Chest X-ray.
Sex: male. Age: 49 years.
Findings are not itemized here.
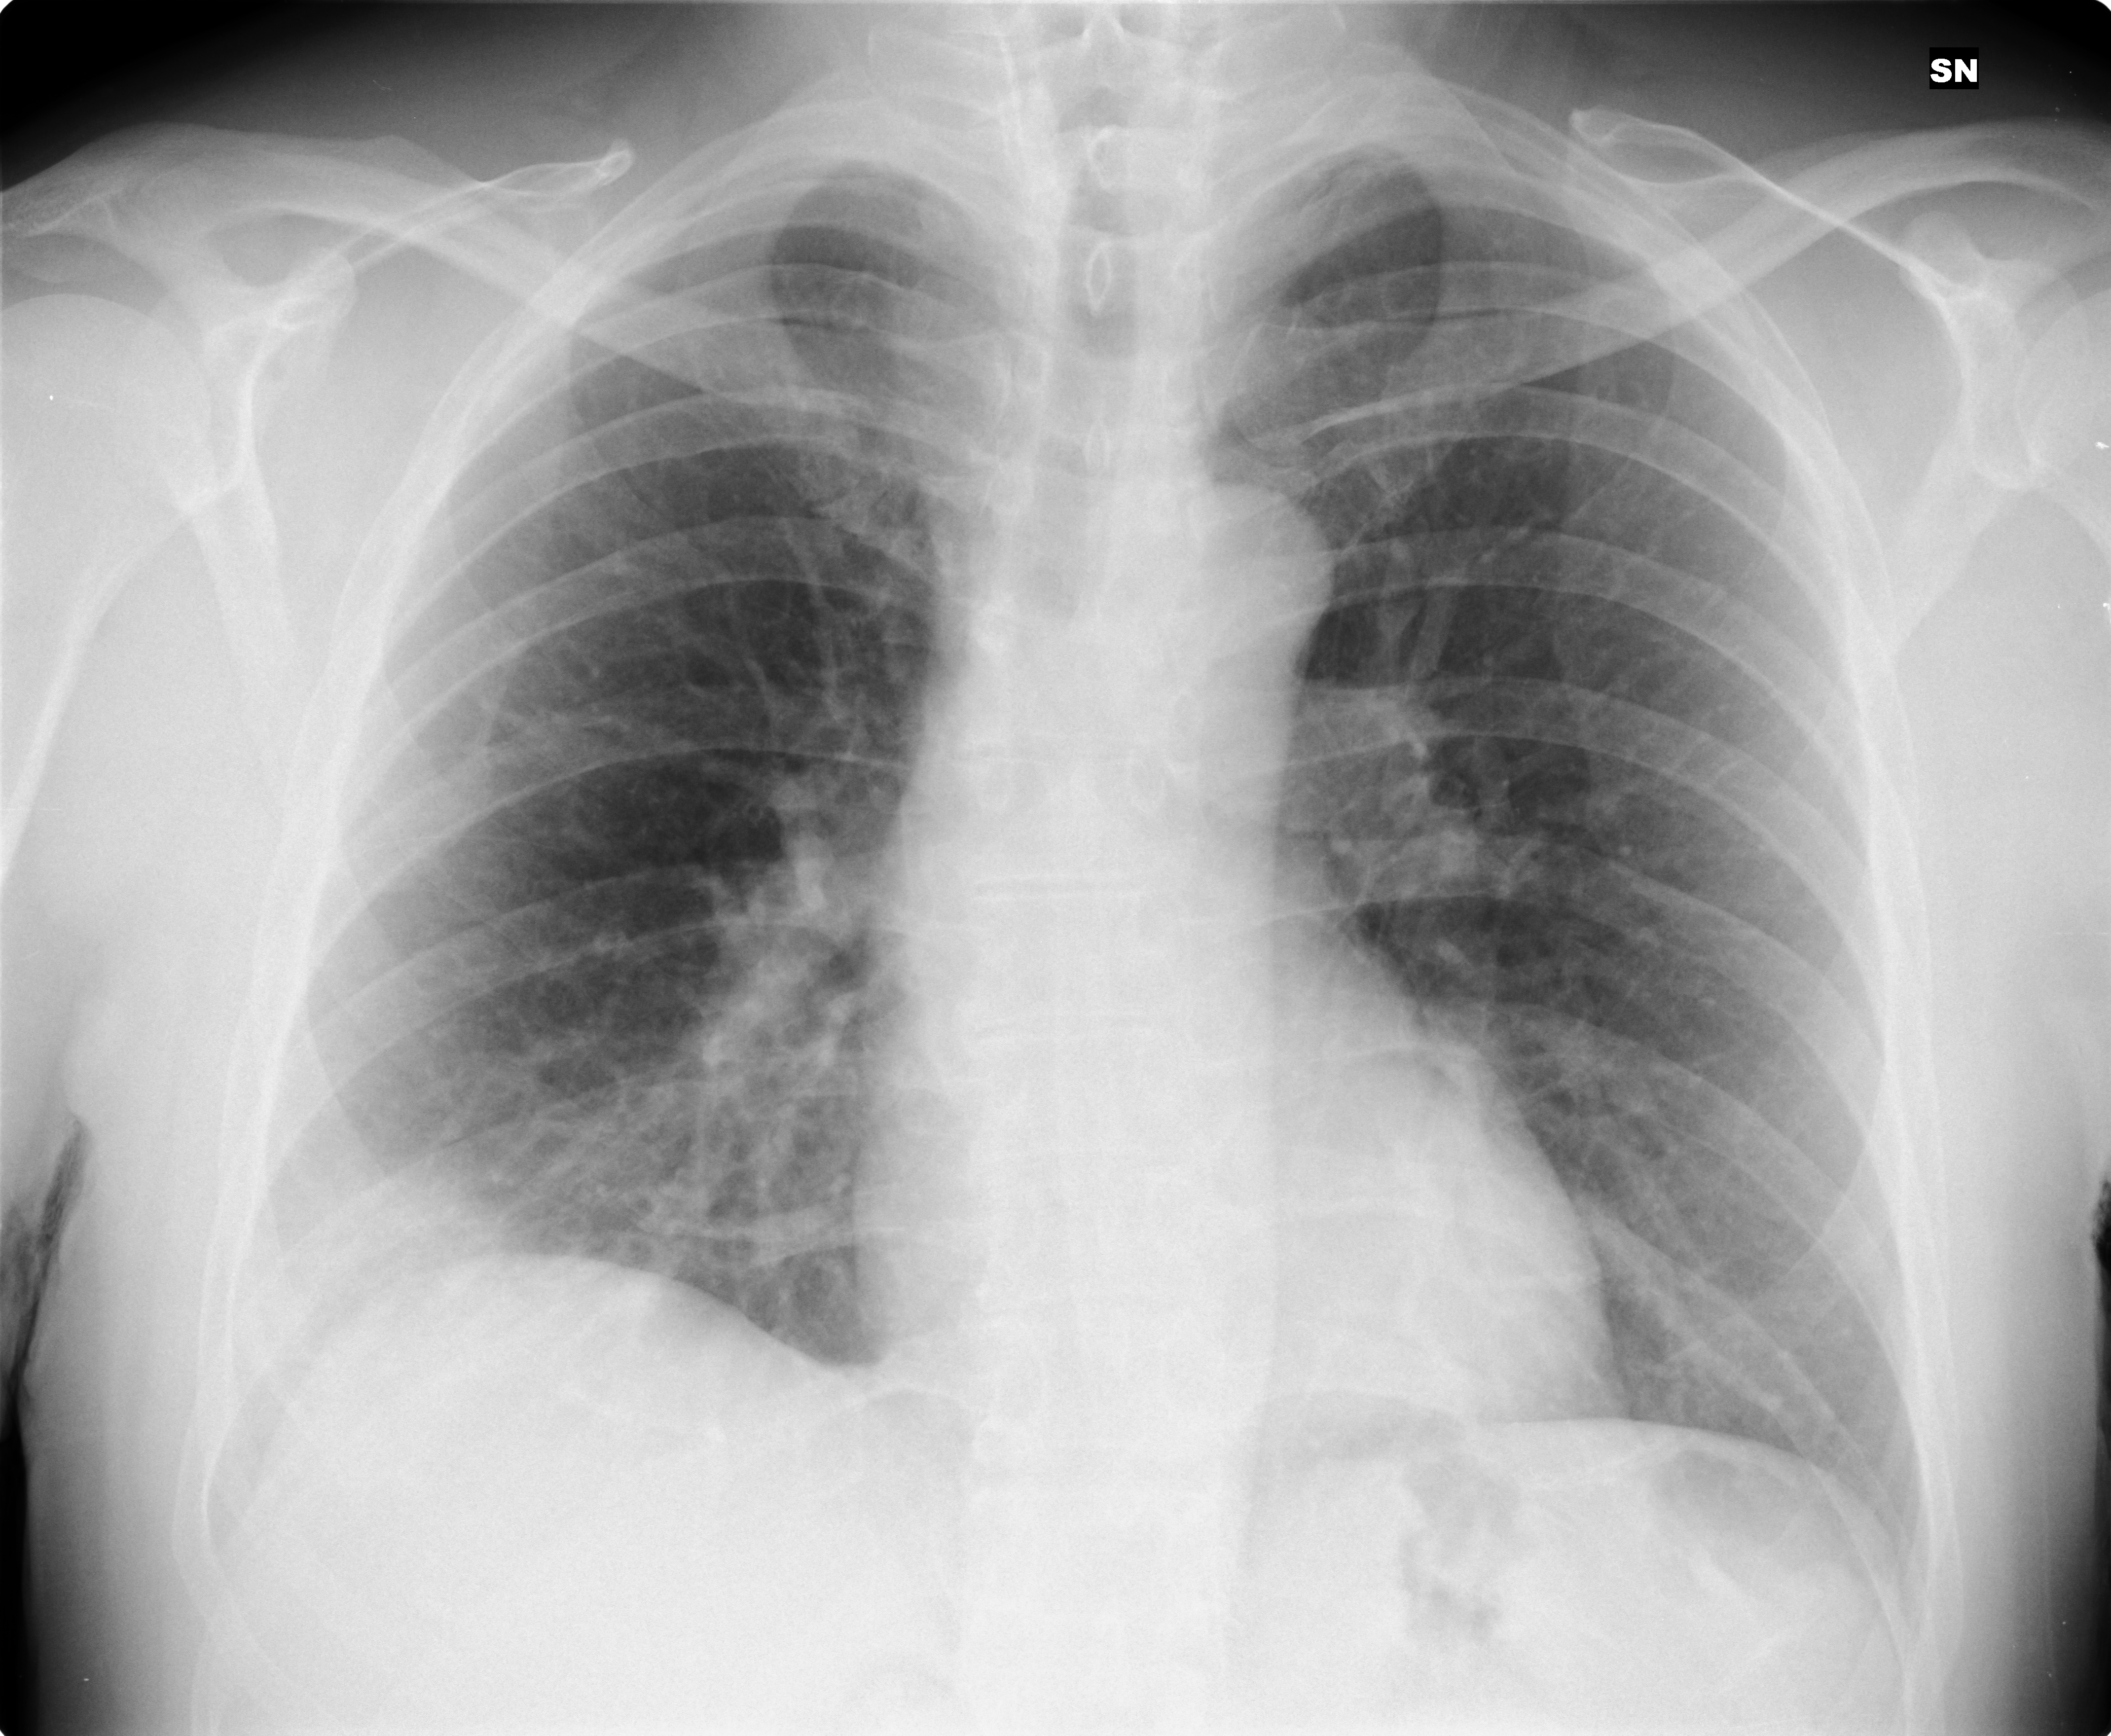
A nasopharyngeal swab did not detect SARS-CoV-2 in this patient.
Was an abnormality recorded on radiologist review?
No. The radiologists saw no apparent lung abnormality.